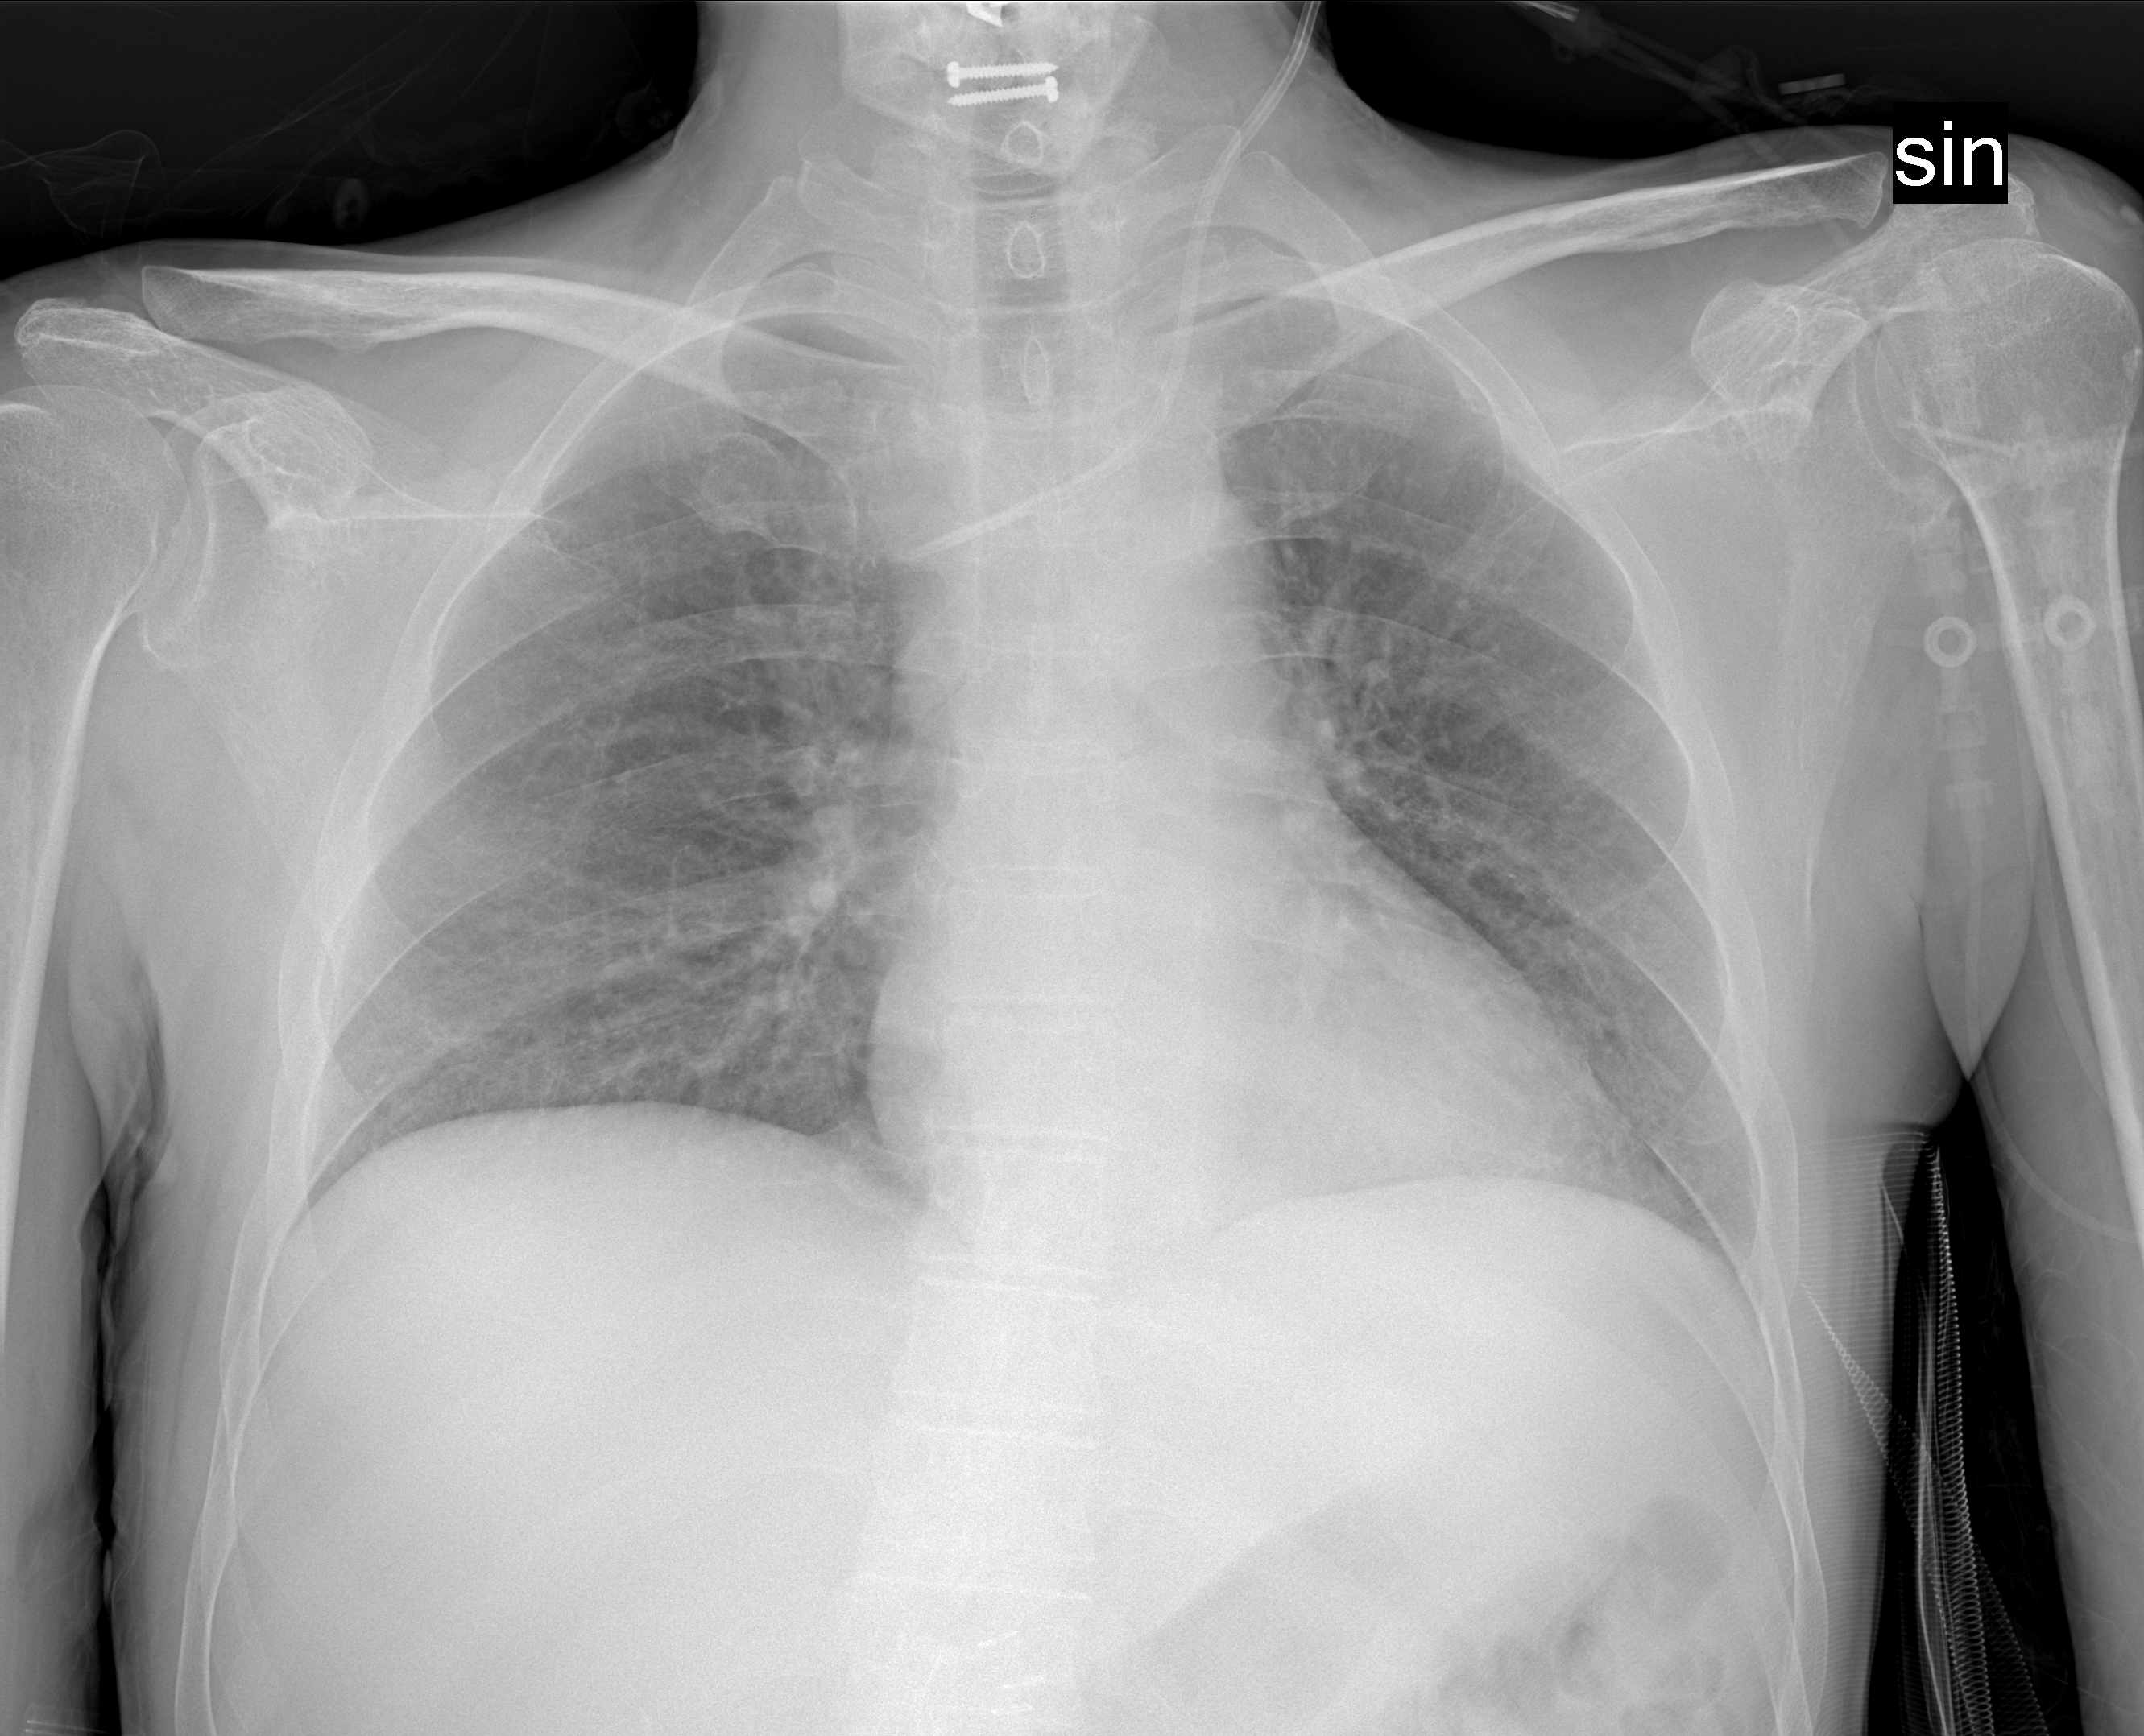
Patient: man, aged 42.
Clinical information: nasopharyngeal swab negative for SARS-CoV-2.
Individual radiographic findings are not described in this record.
This is a chest radiograph in the AP projection.
The radiologists saw no apparent lung abnormality.